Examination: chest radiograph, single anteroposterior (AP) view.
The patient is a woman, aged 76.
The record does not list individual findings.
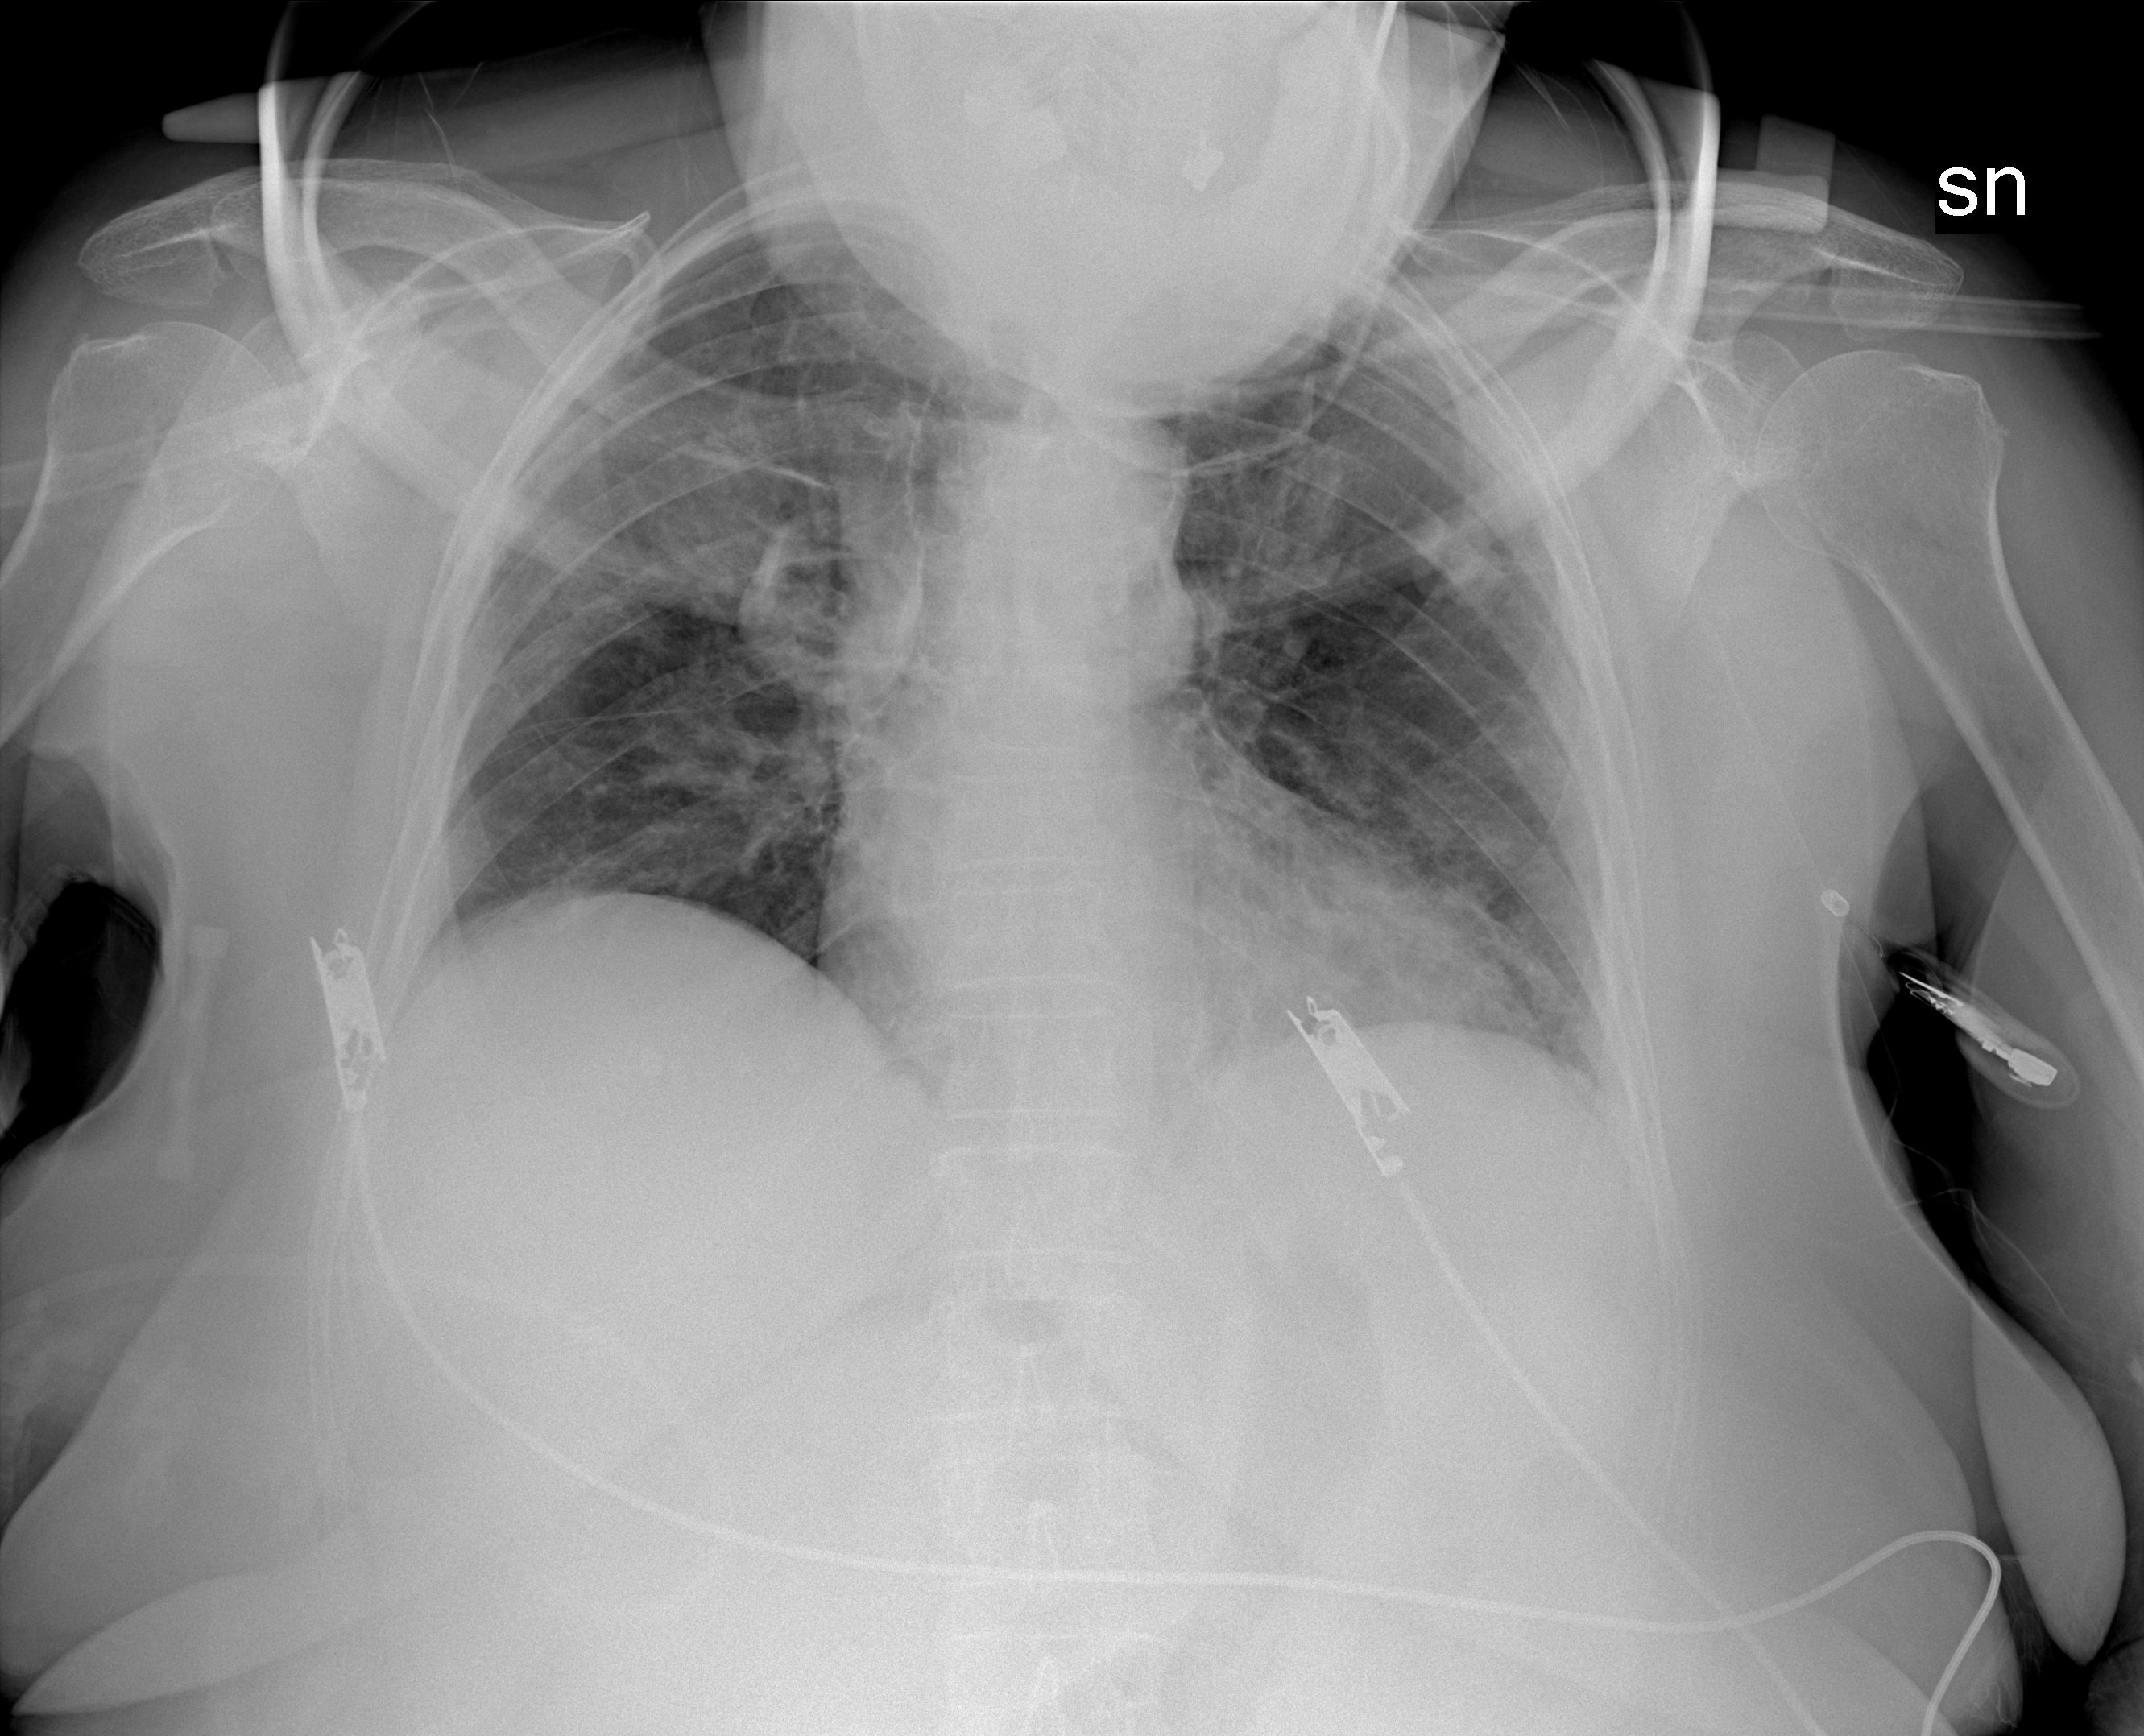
The patient's COVID-19 swab test came back positive.
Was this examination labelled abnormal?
Yes. On radiologist review, at least one radiological finding was present.